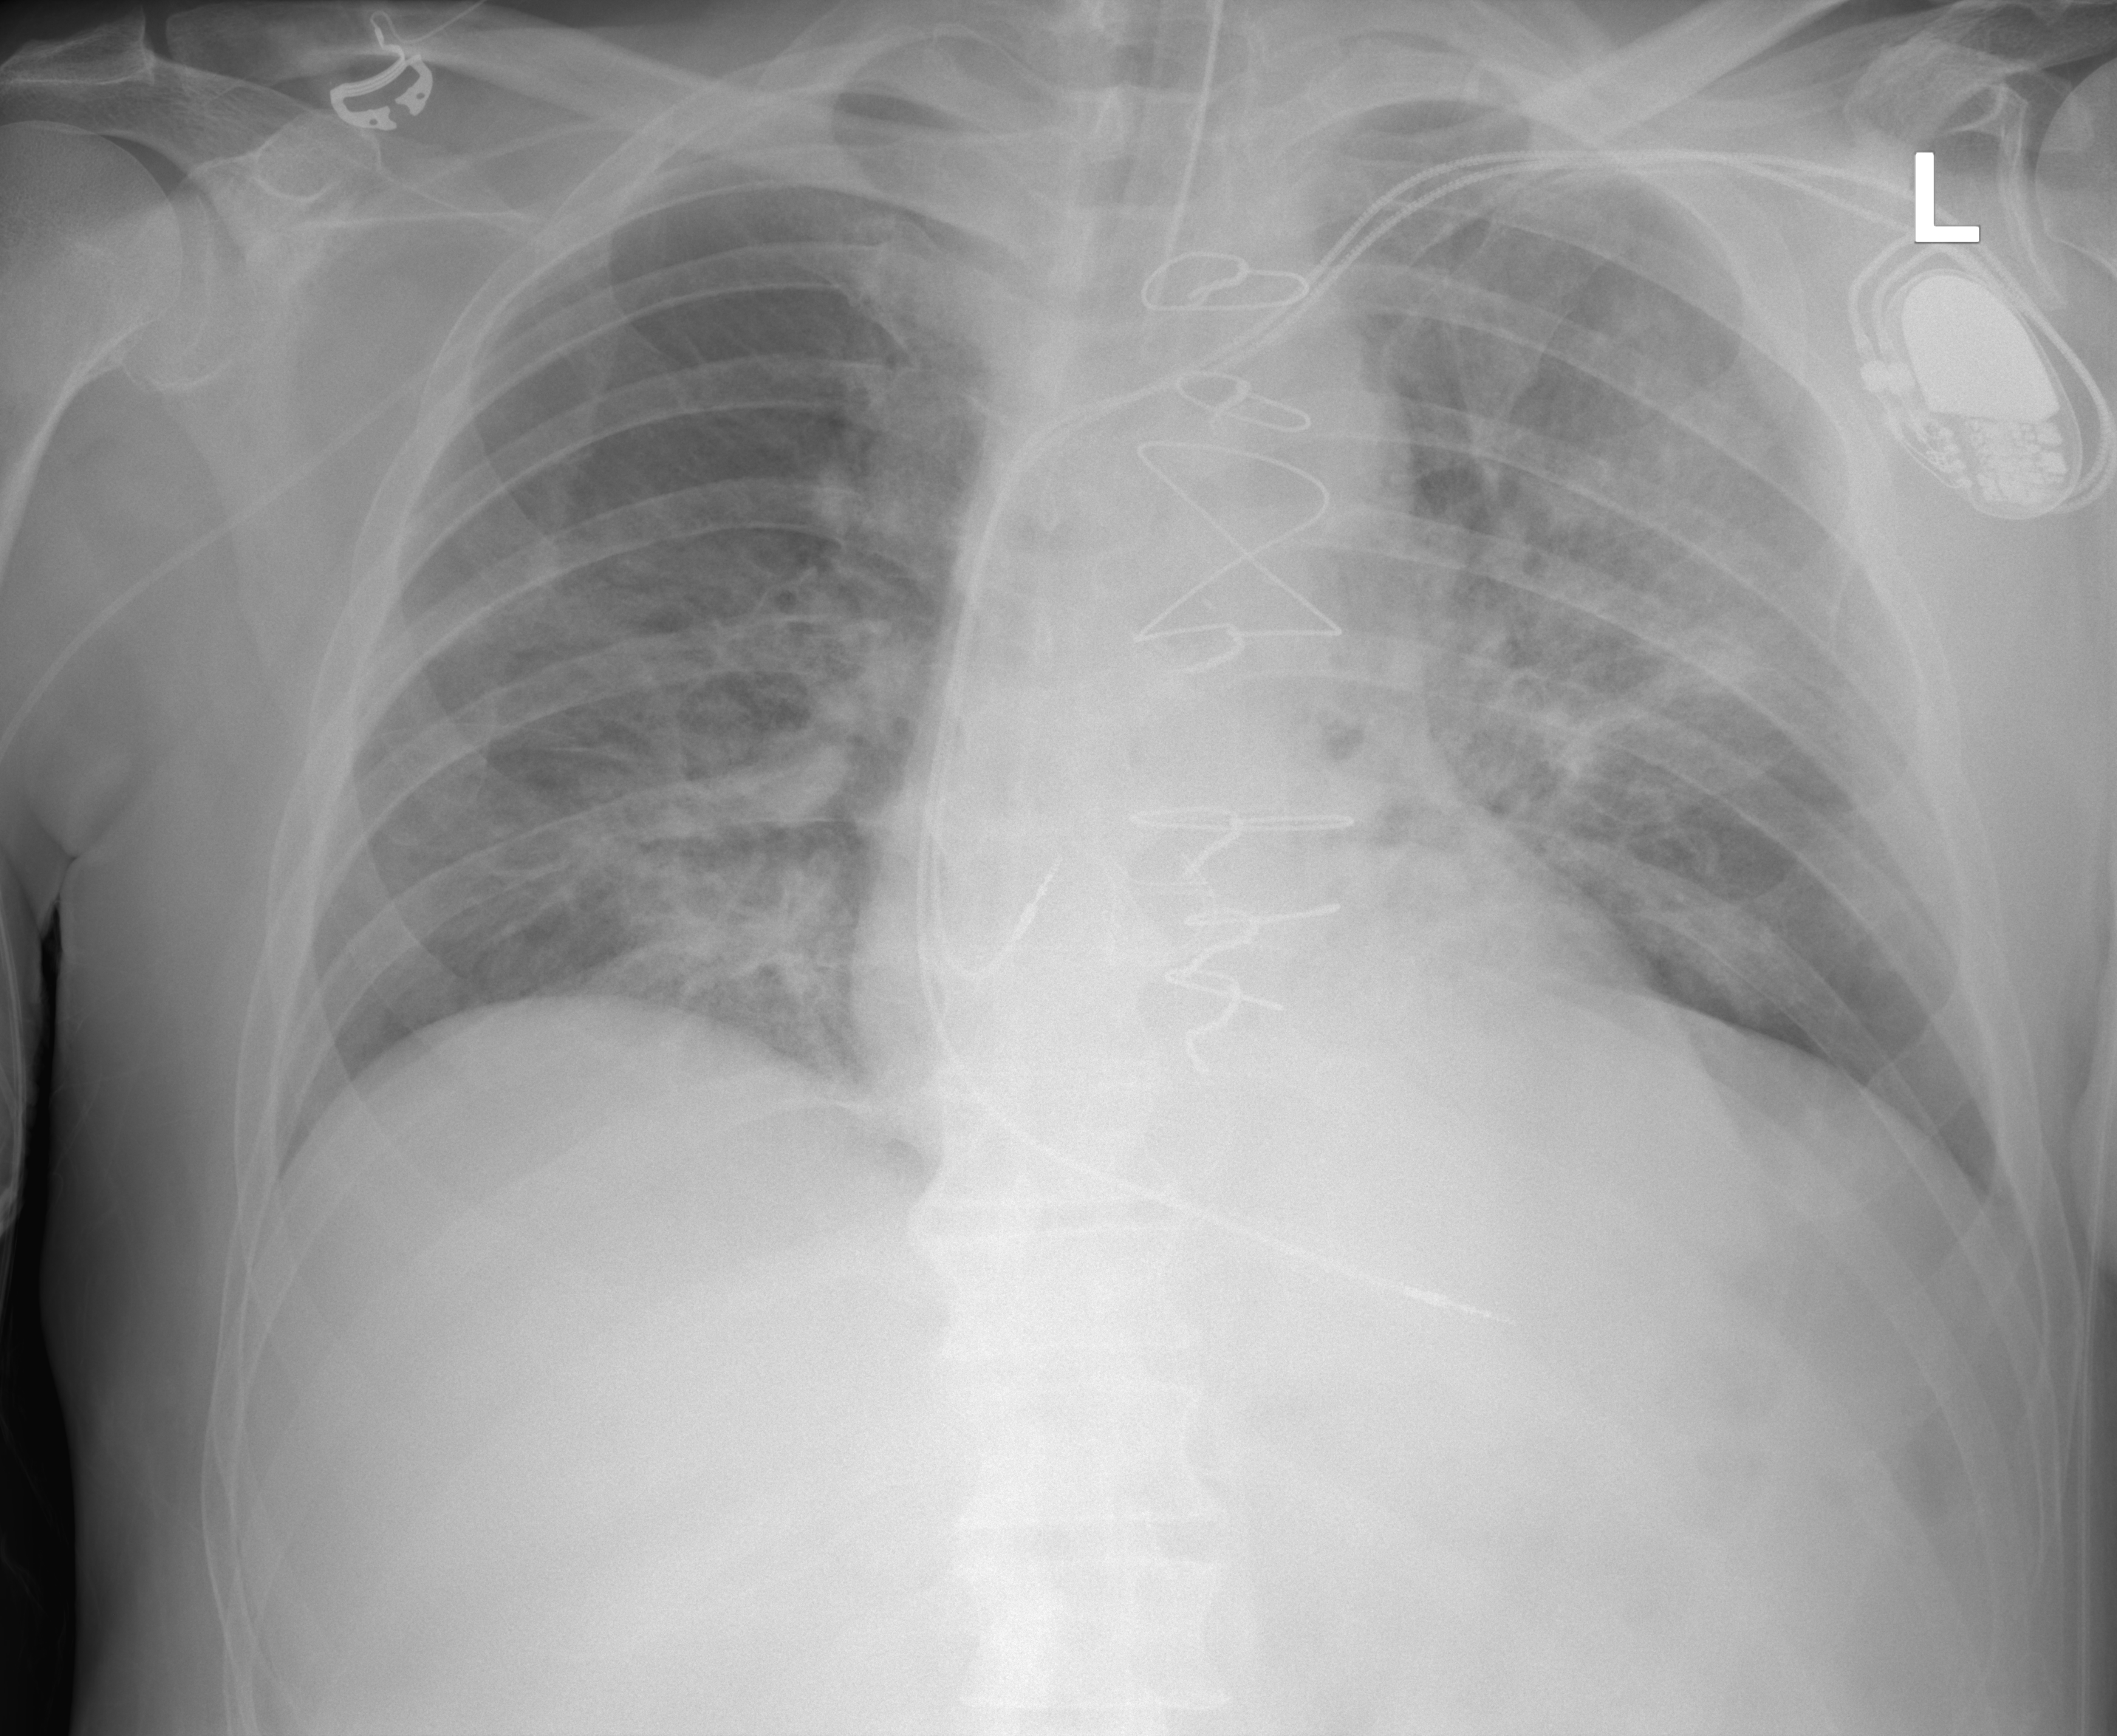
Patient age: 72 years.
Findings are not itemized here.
Study: chest X-ray
View: AP
Patient sex: male
SARS-CoV-2 swab result: positive
Finding label: abnormal (finding recorded)